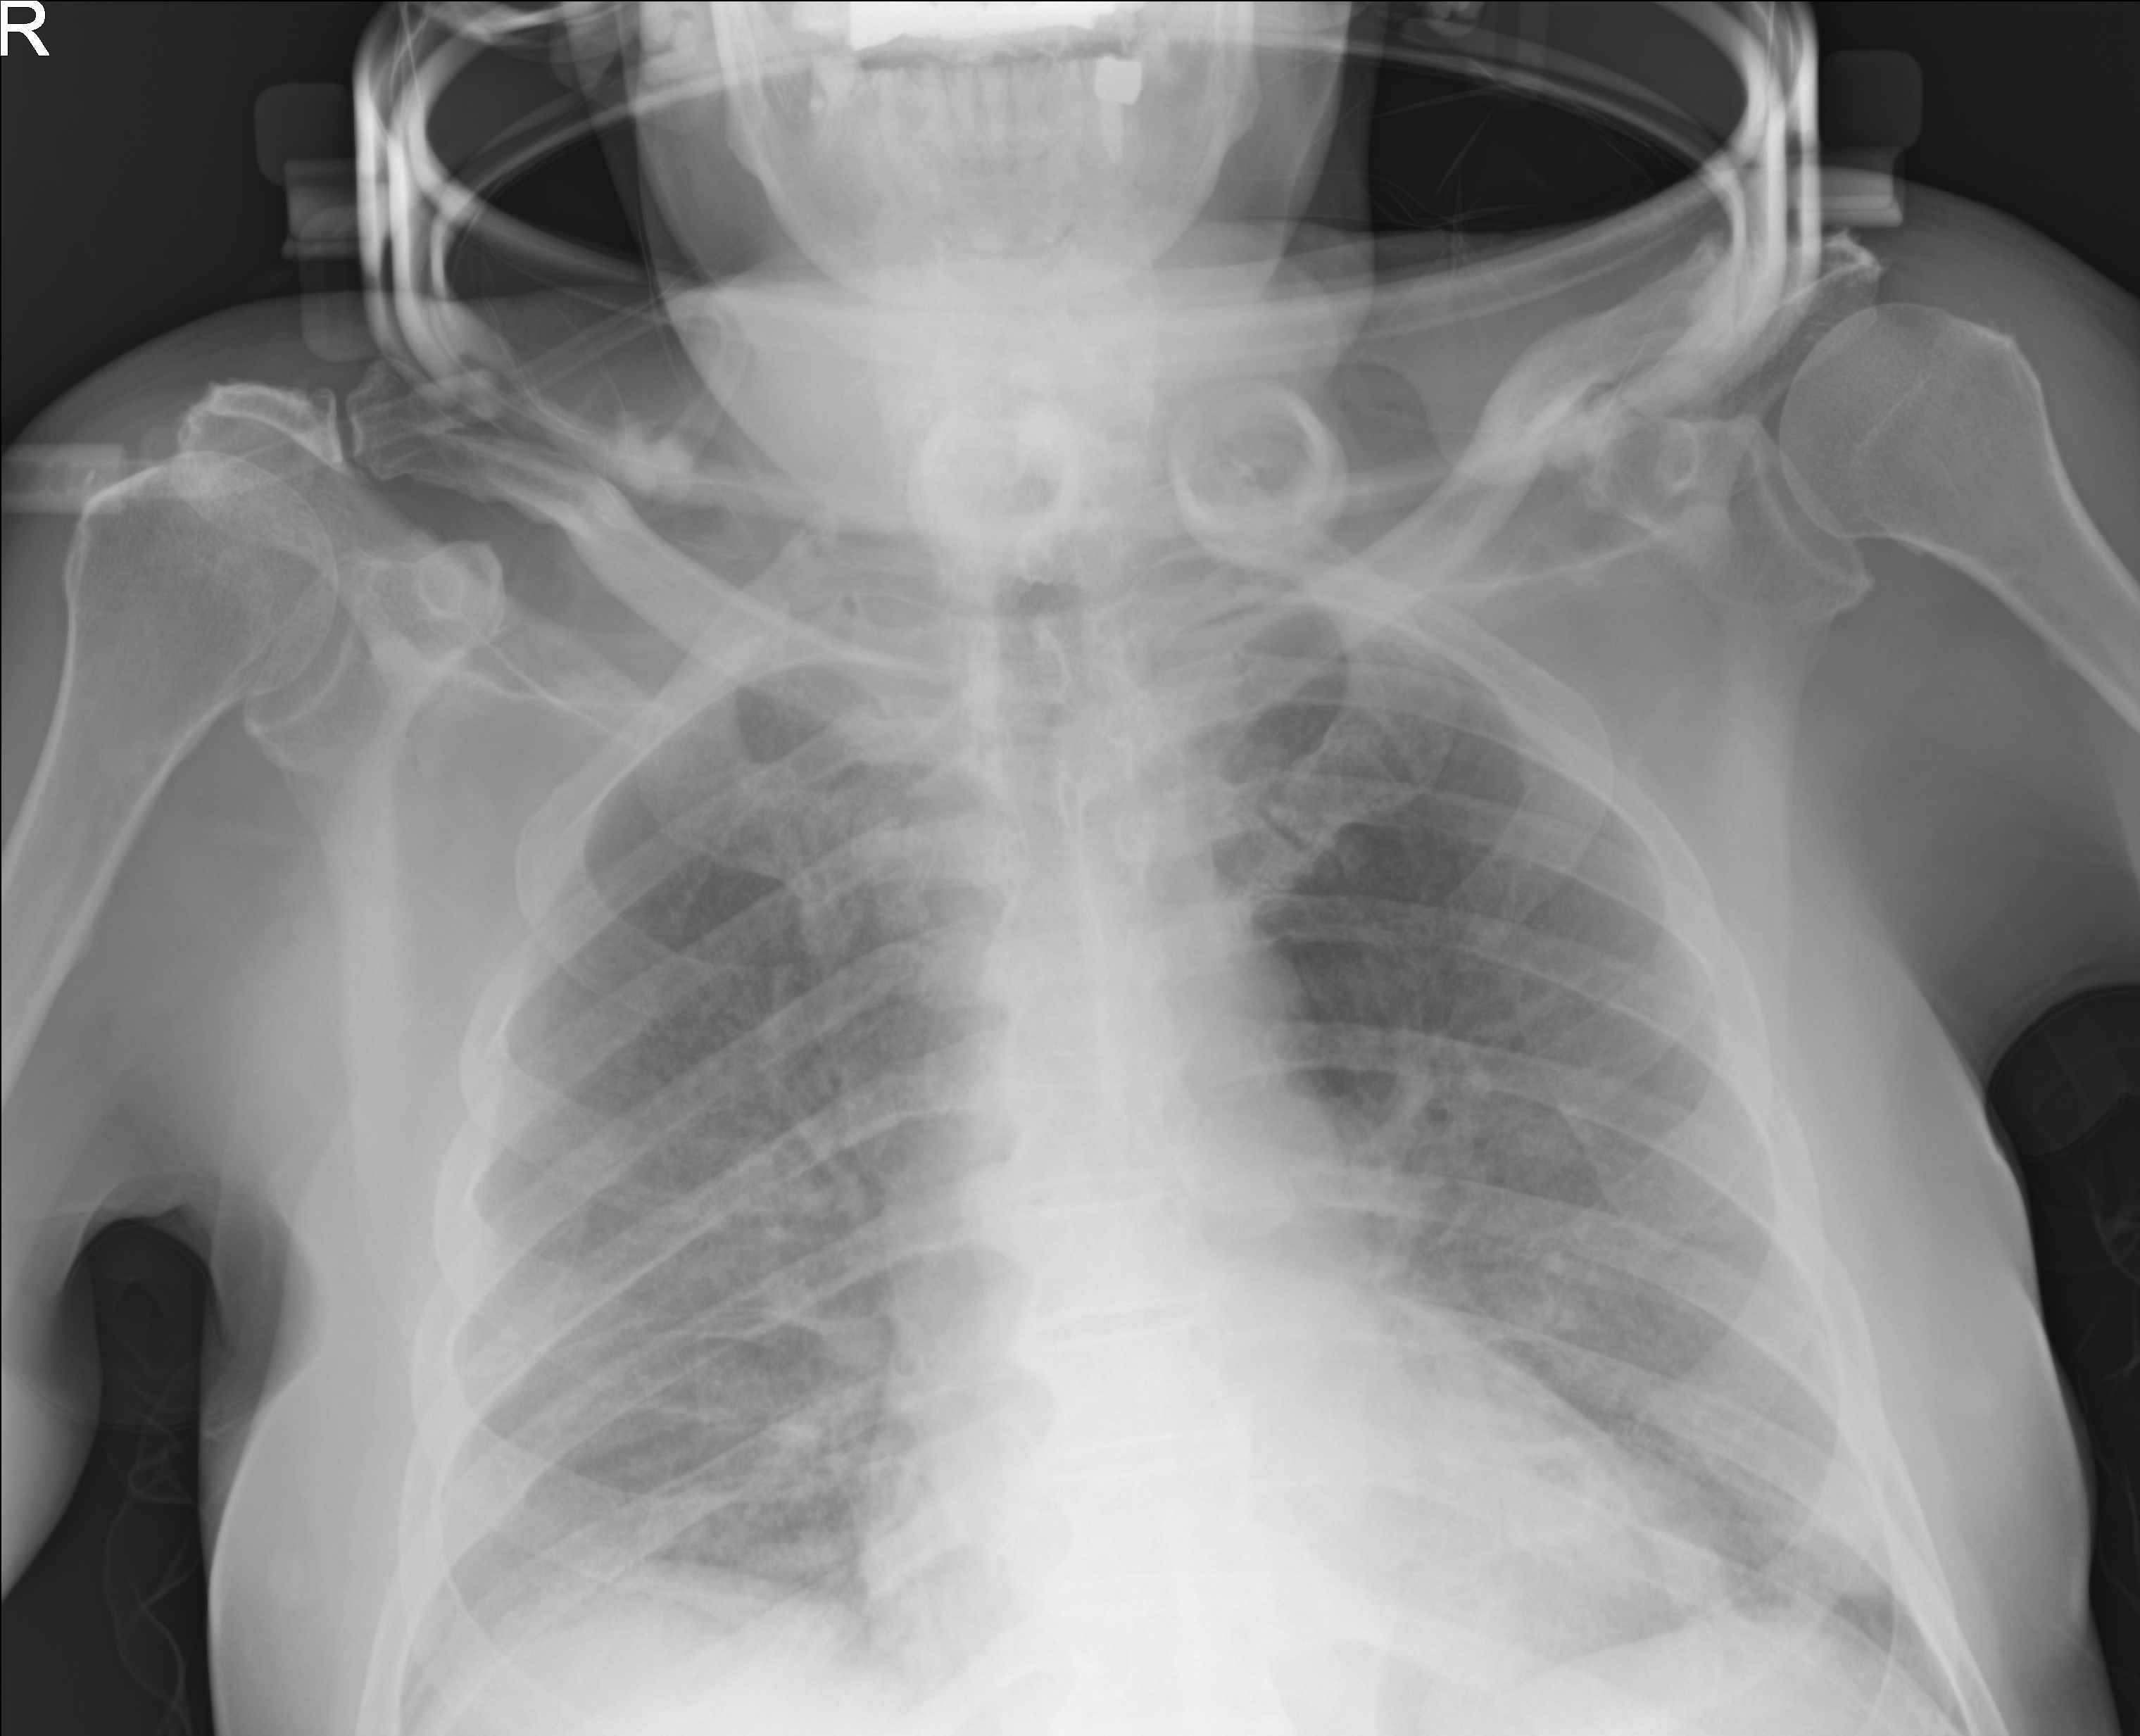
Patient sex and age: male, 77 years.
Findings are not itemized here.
Radiograph of the thorax, AP (anteroposterior) projection.
The patient's COVID-19 swab test came back positive.